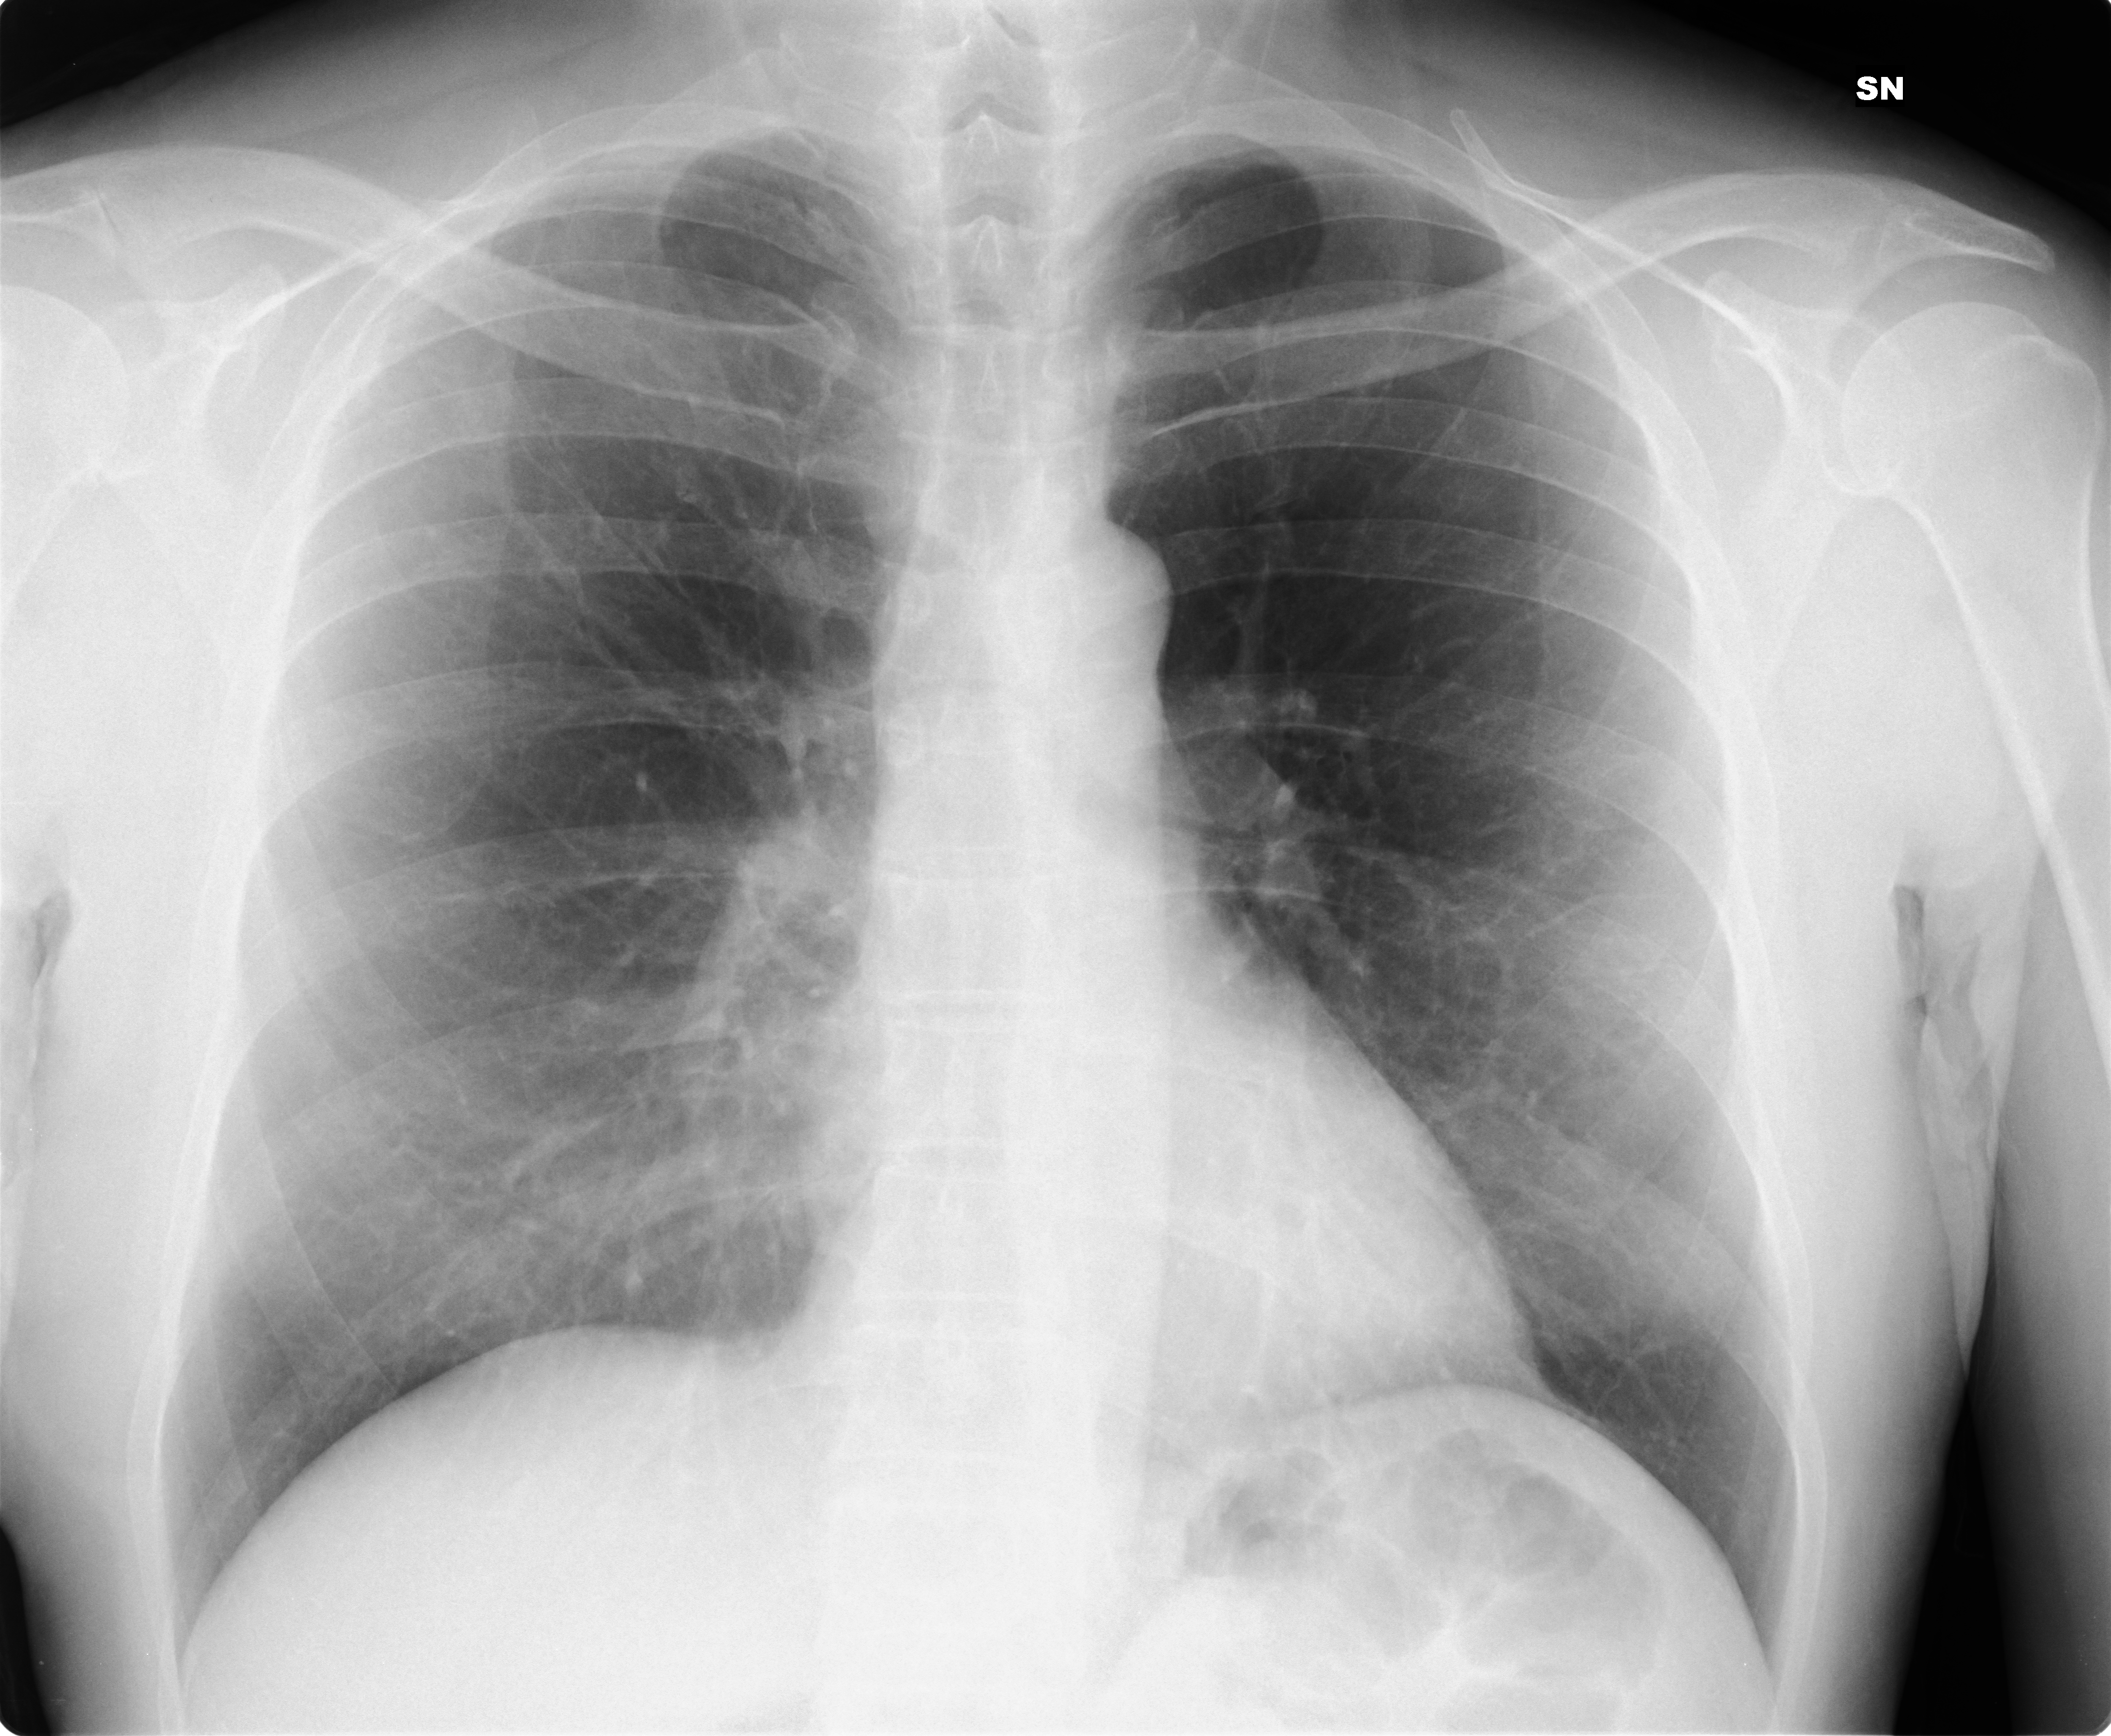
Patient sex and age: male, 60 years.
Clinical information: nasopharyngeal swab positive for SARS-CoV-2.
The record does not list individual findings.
Plain film of the chest.
Radiologists recorded no apparent lung abnormality.